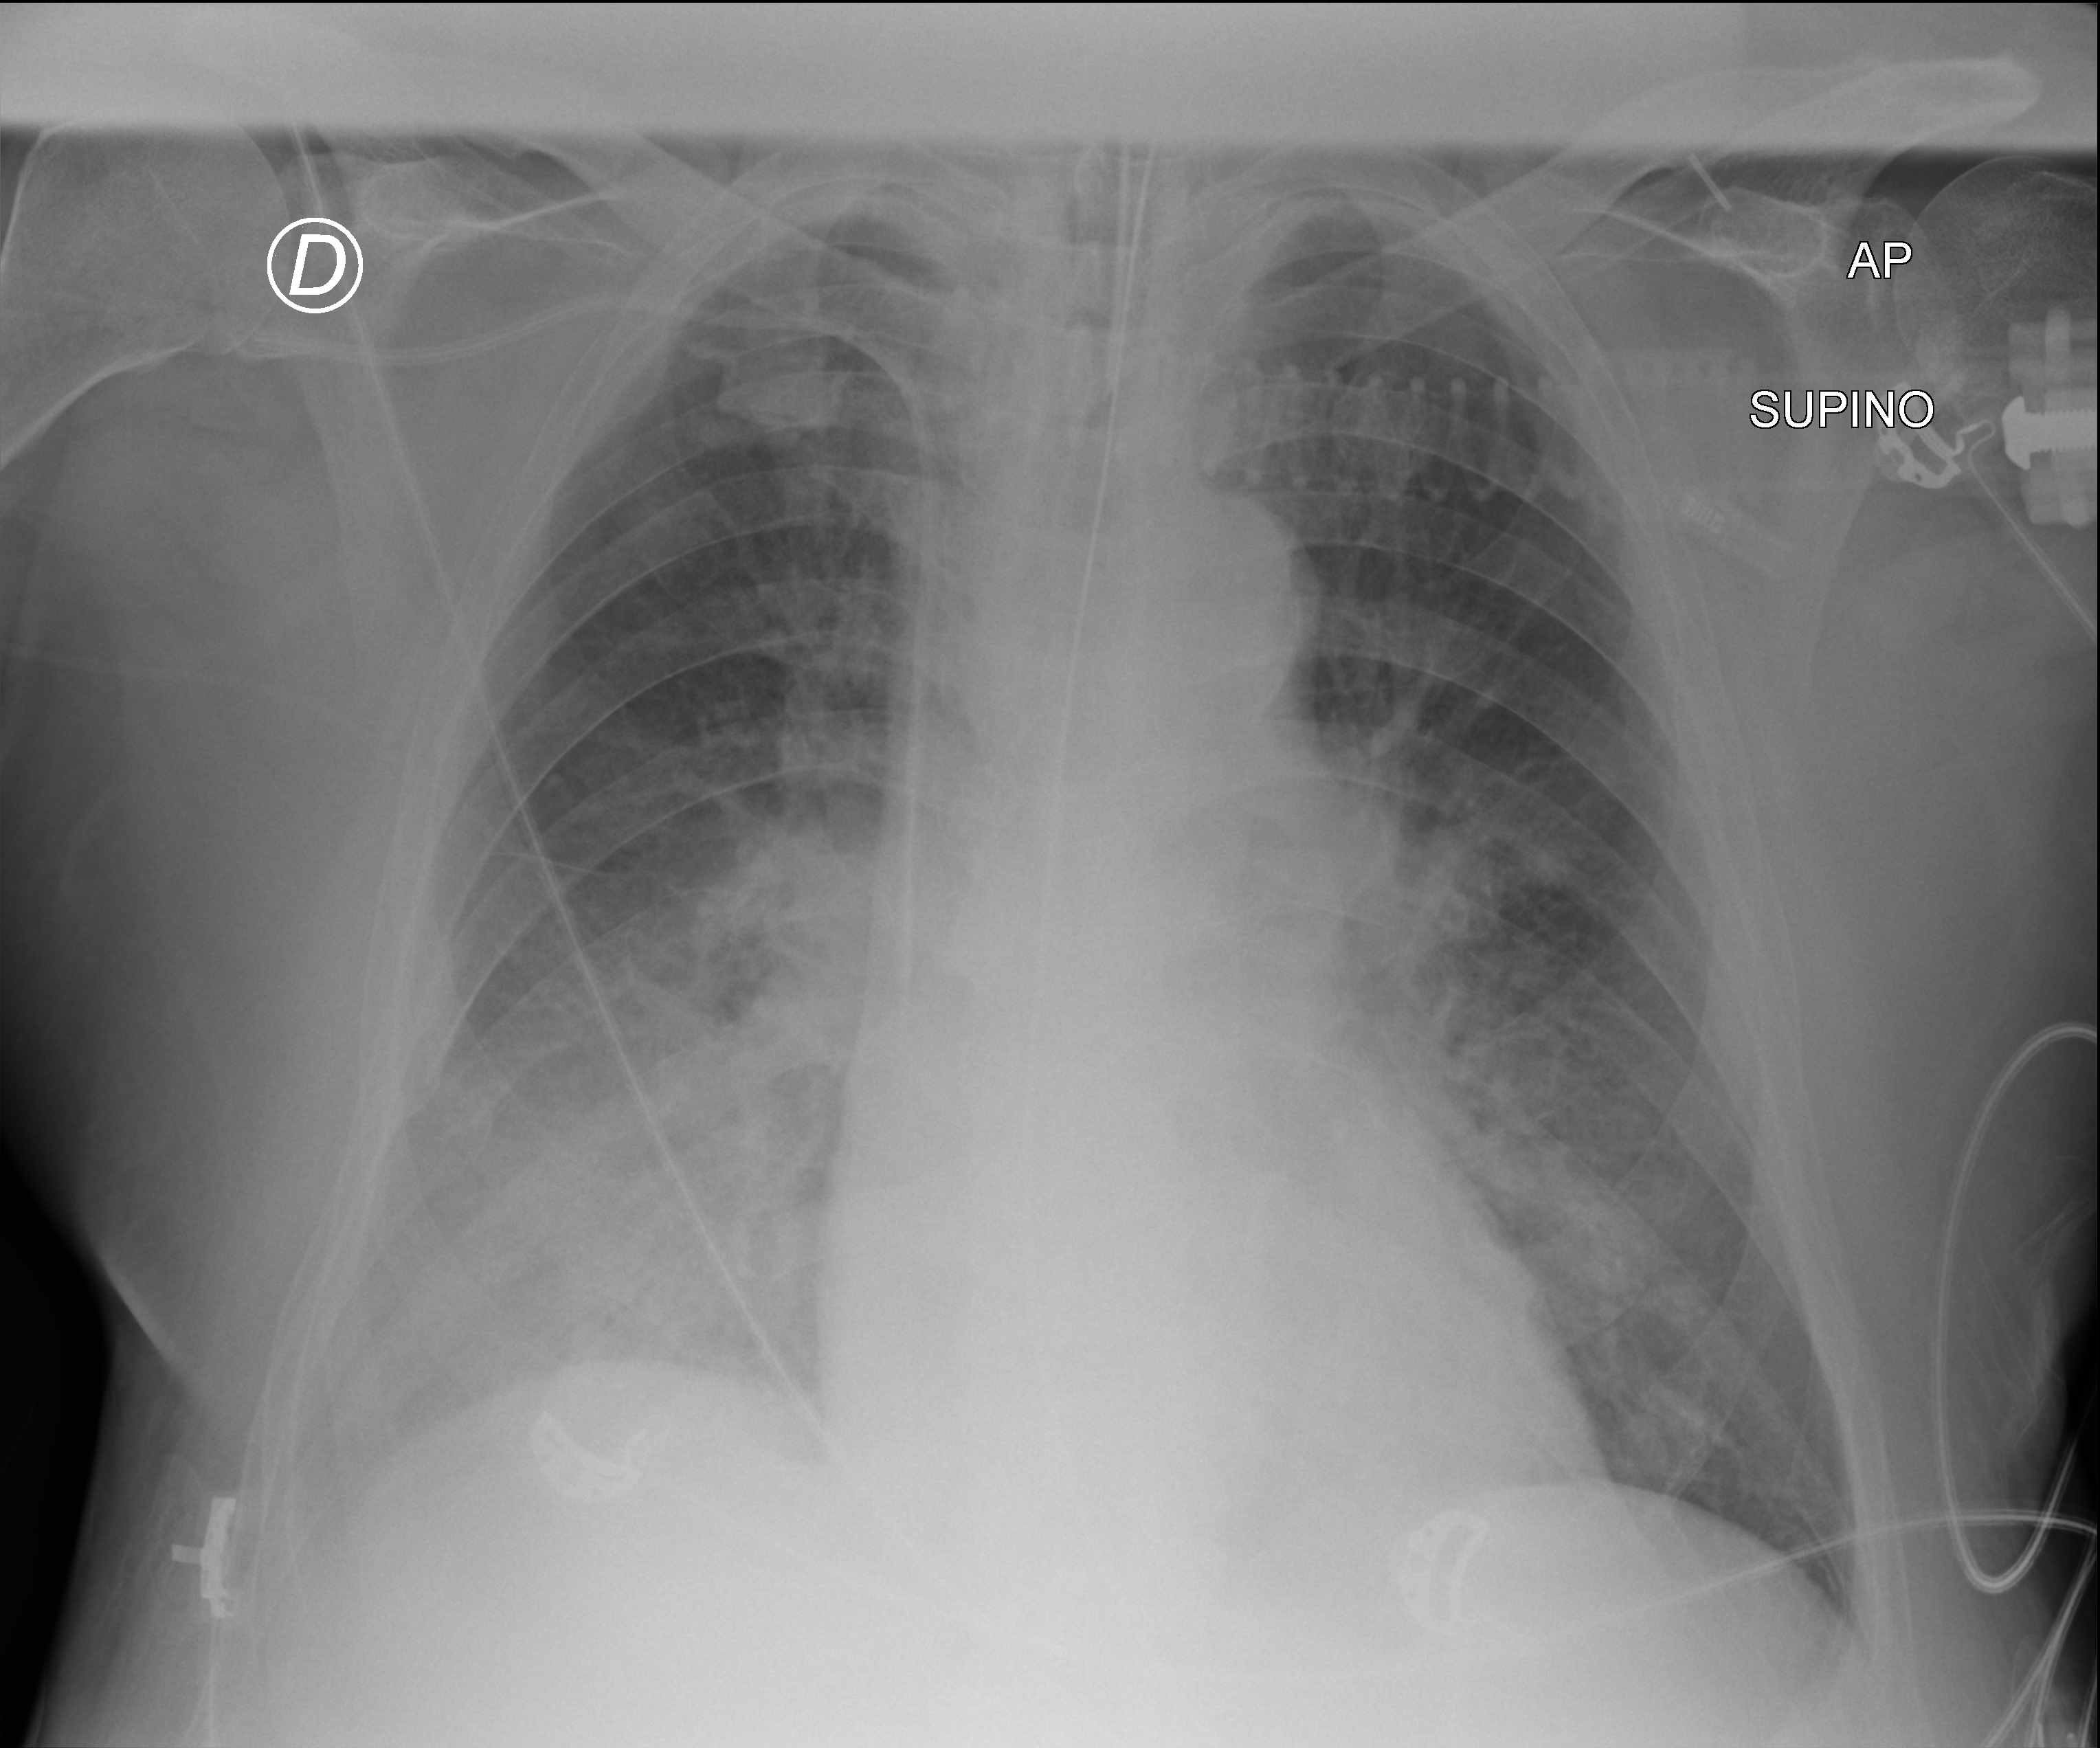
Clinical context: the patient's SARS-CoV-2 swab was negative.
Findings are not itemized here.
Examination: chest radiograph, single AP view.
An abnormal finding was recorded.